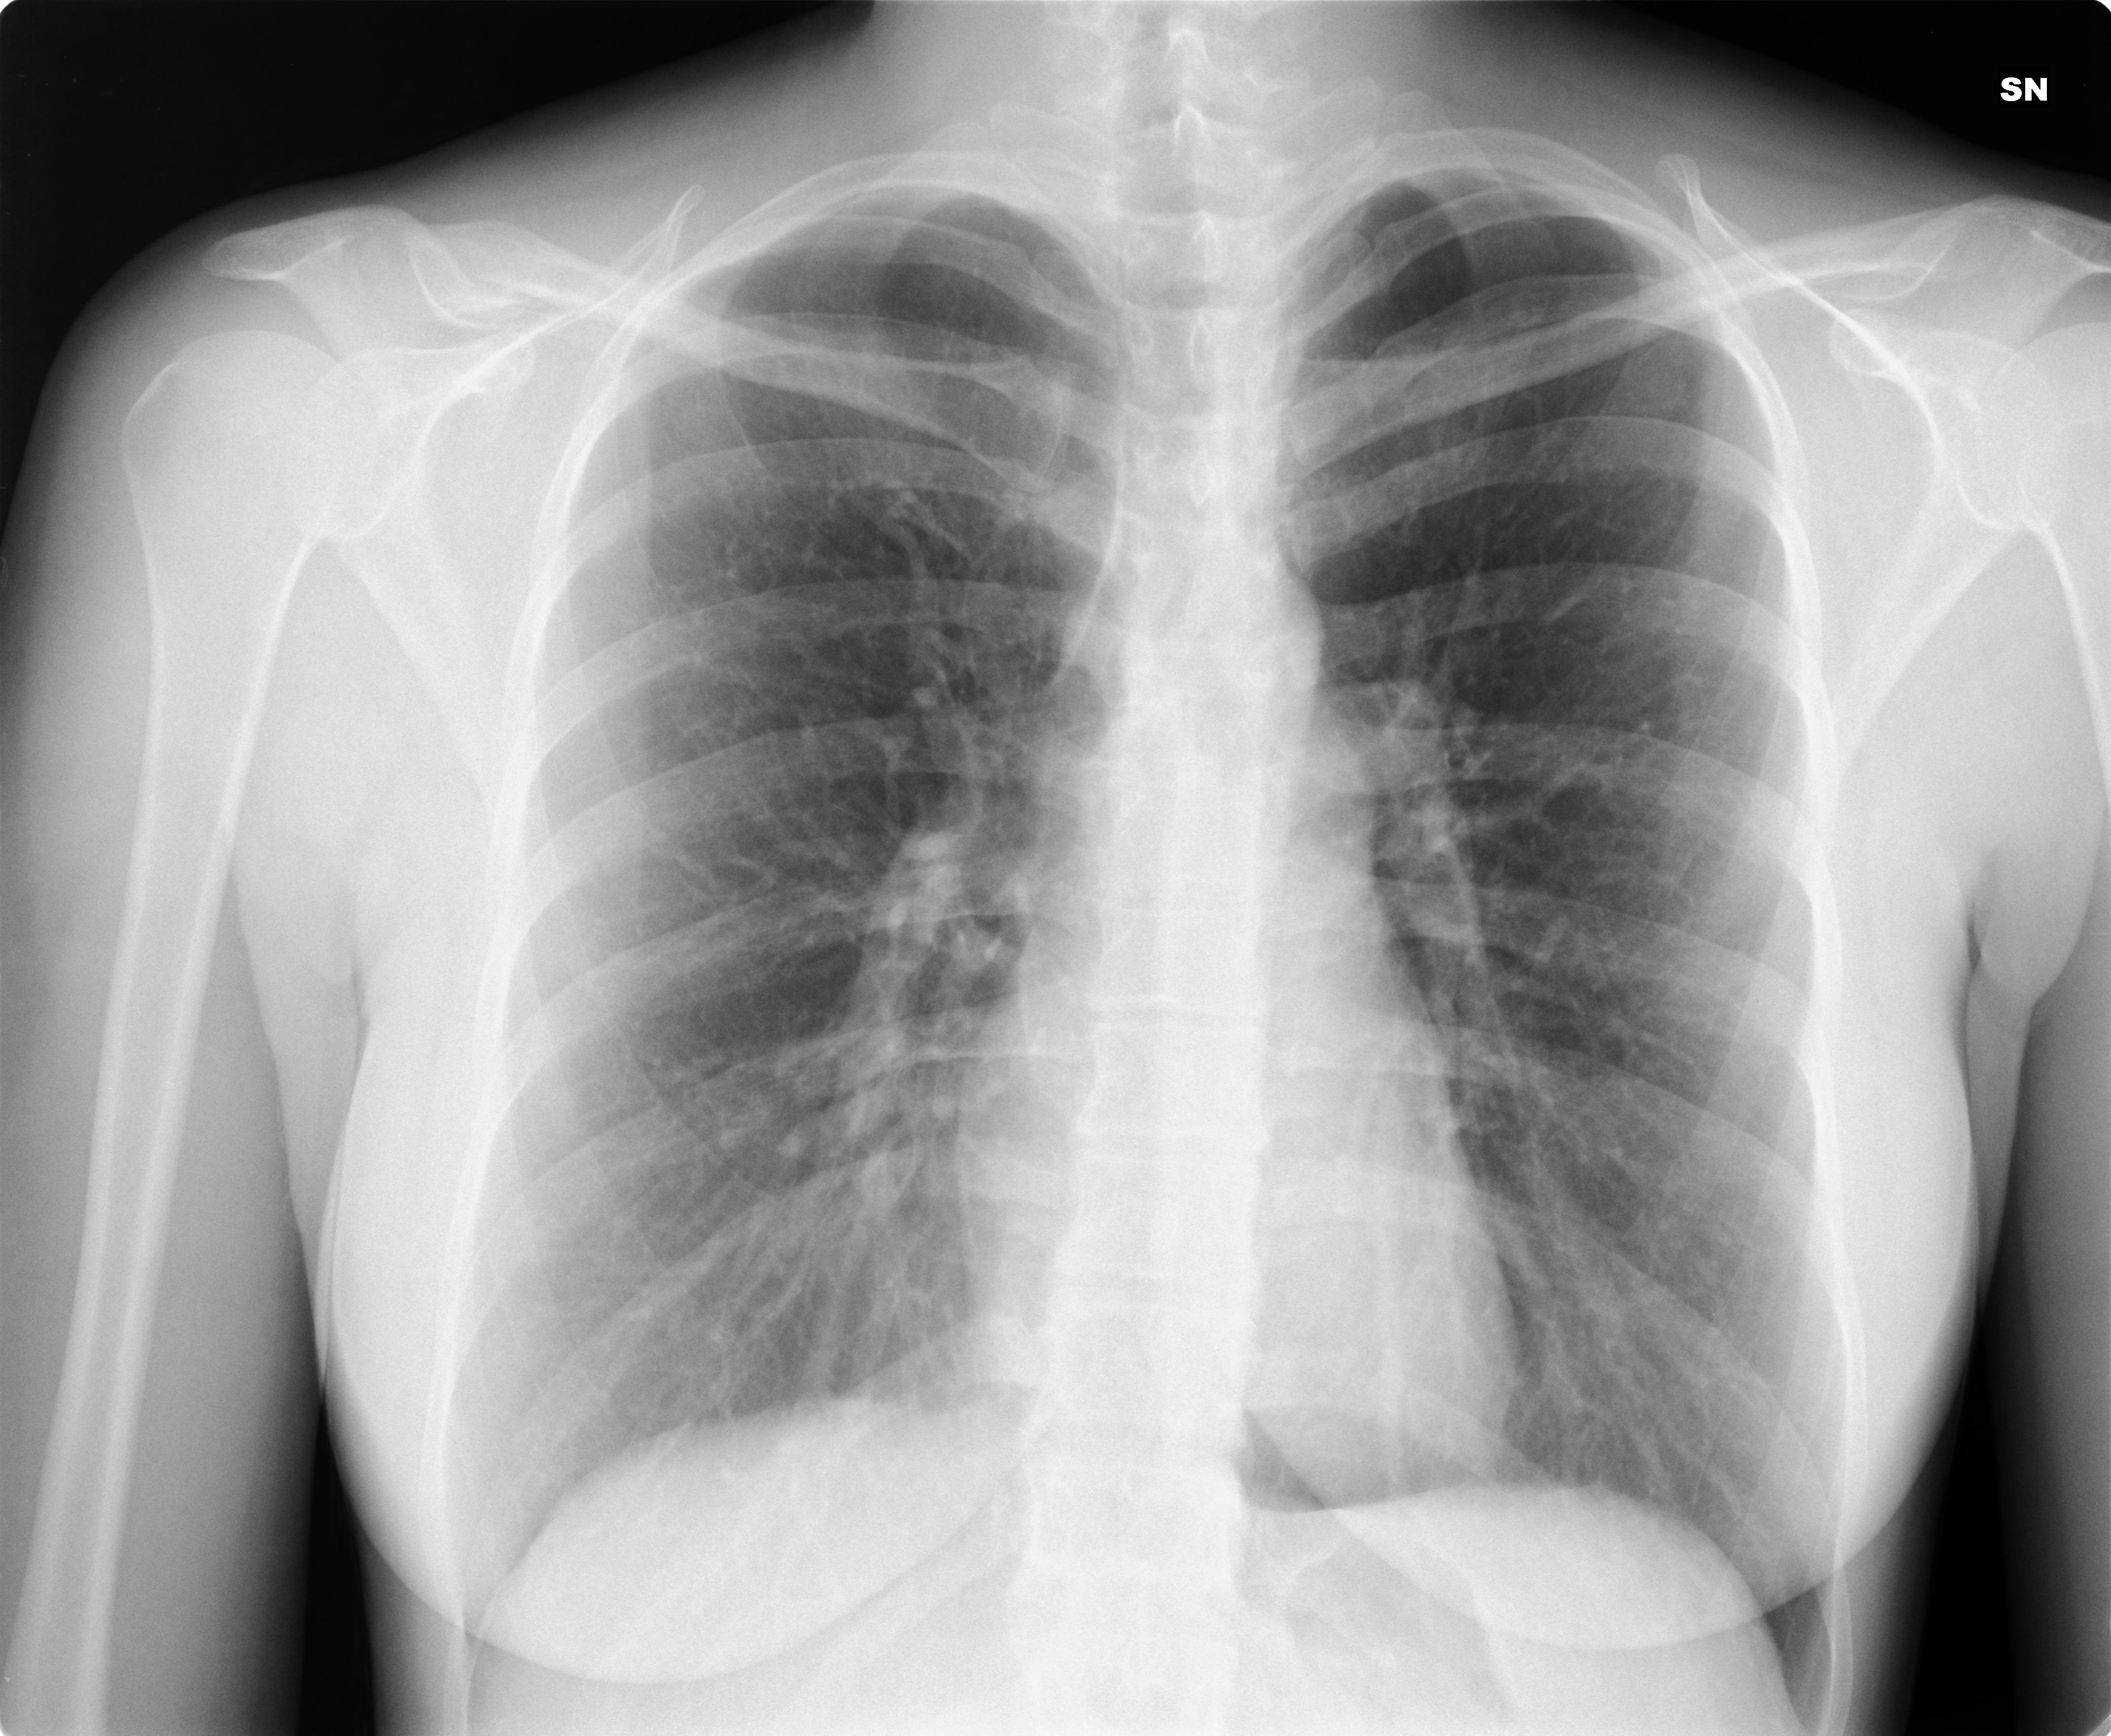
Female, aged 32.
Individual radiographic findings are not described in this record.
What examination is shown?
Plain film of the chest.
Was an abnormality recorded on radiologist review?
No. Review by radiologists found no apparent lung pathology.
A nasopharyngeal swab did not detect SARS-CoV-2 in this patient.